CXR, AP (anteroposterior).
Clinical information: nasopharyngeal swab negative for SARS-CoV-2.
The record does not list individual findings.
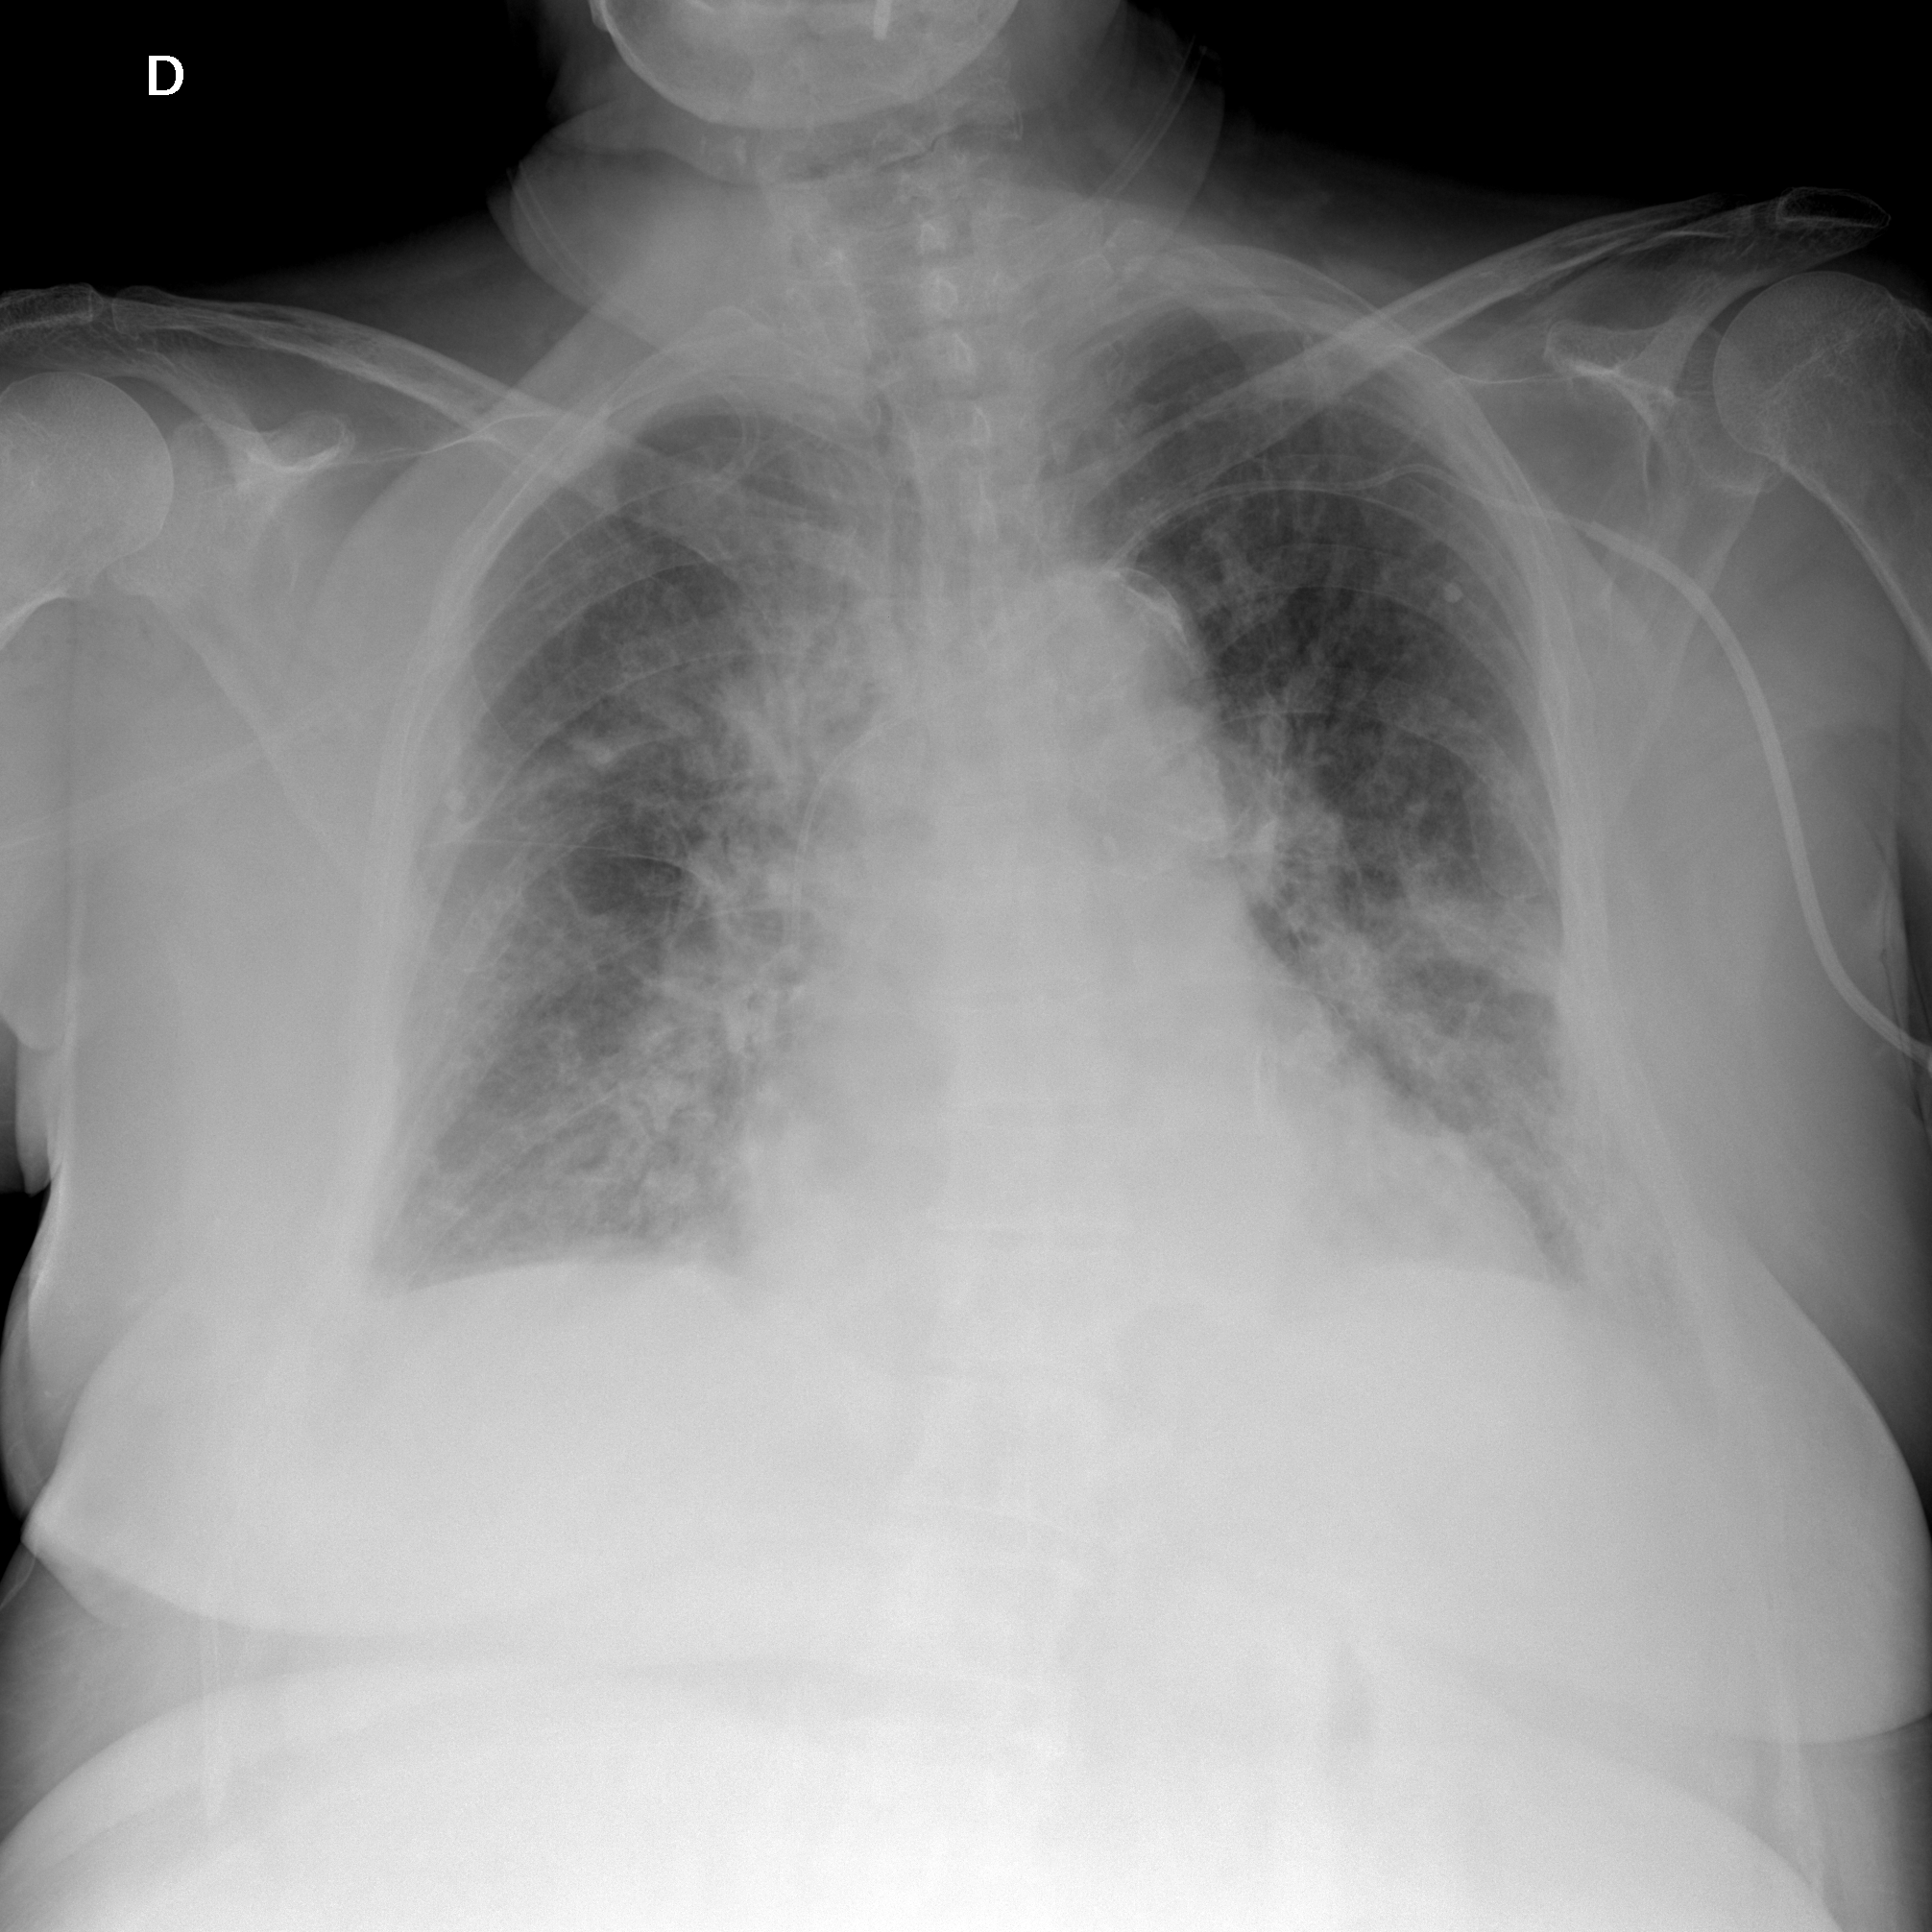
The examination was classed as showing a radiological finding.